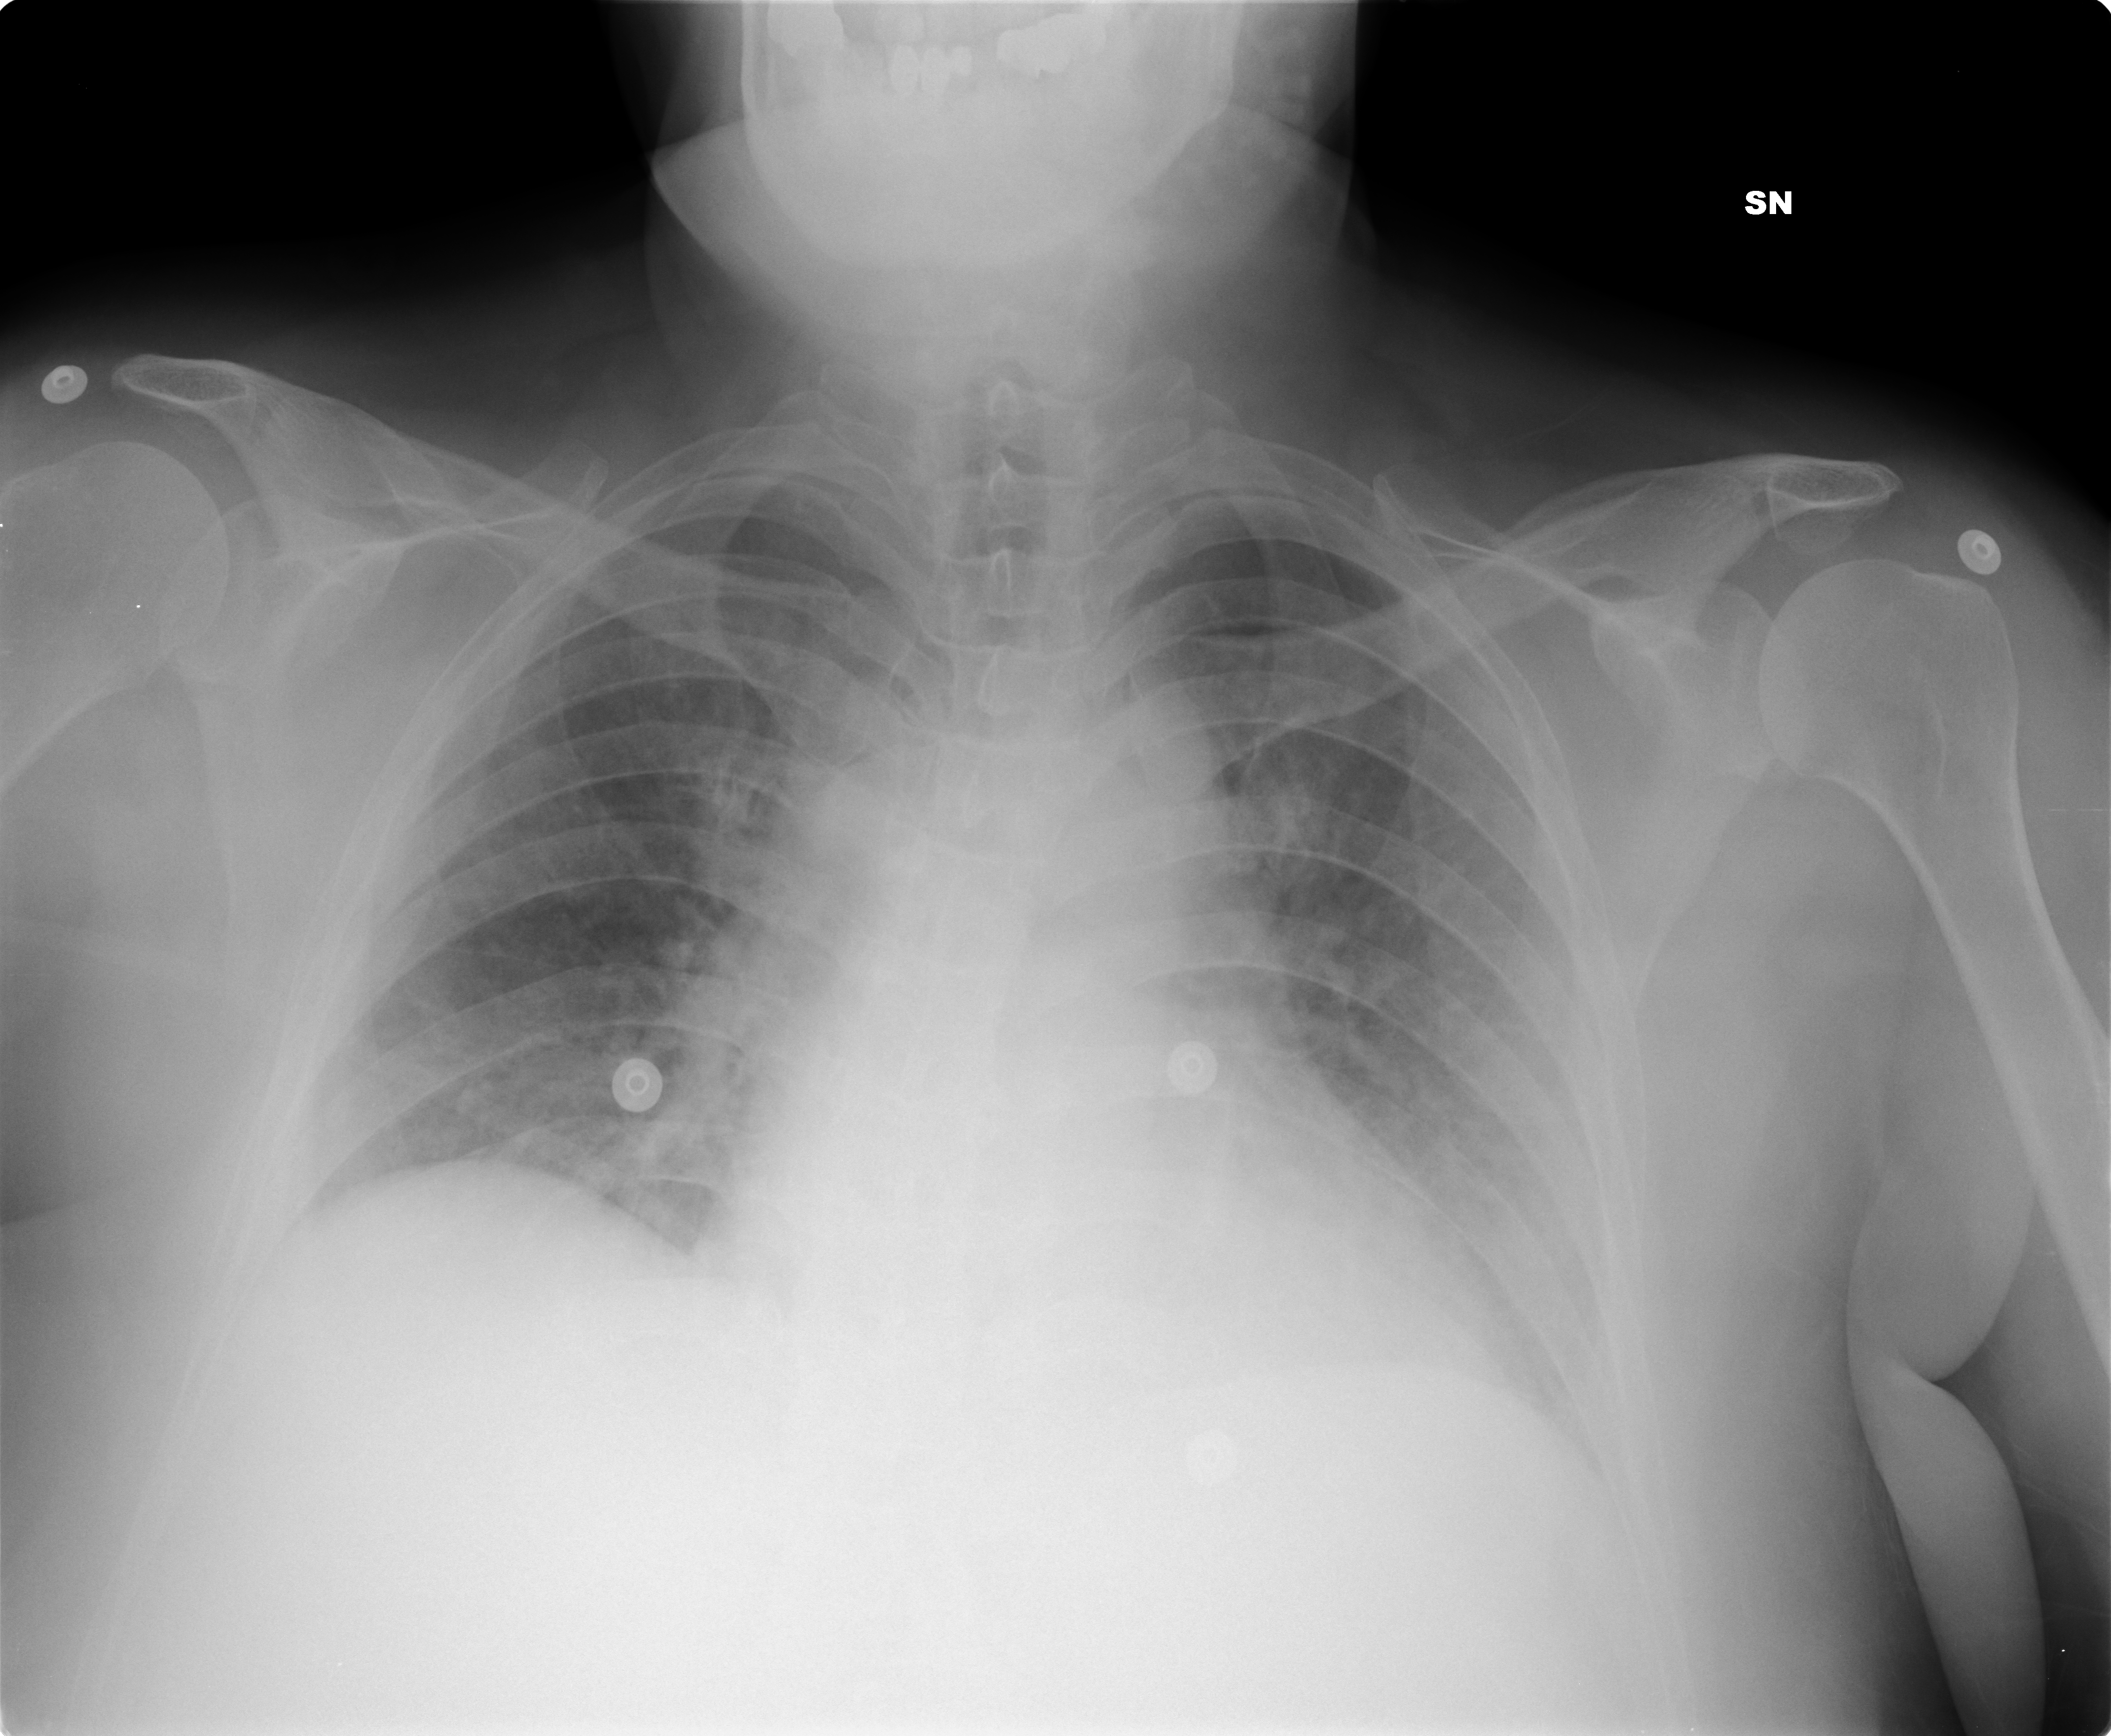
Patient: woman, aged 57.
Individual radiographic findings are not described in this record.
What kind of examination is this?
Chest radiograph.
The patient's COVID-19 swab test came back negative.